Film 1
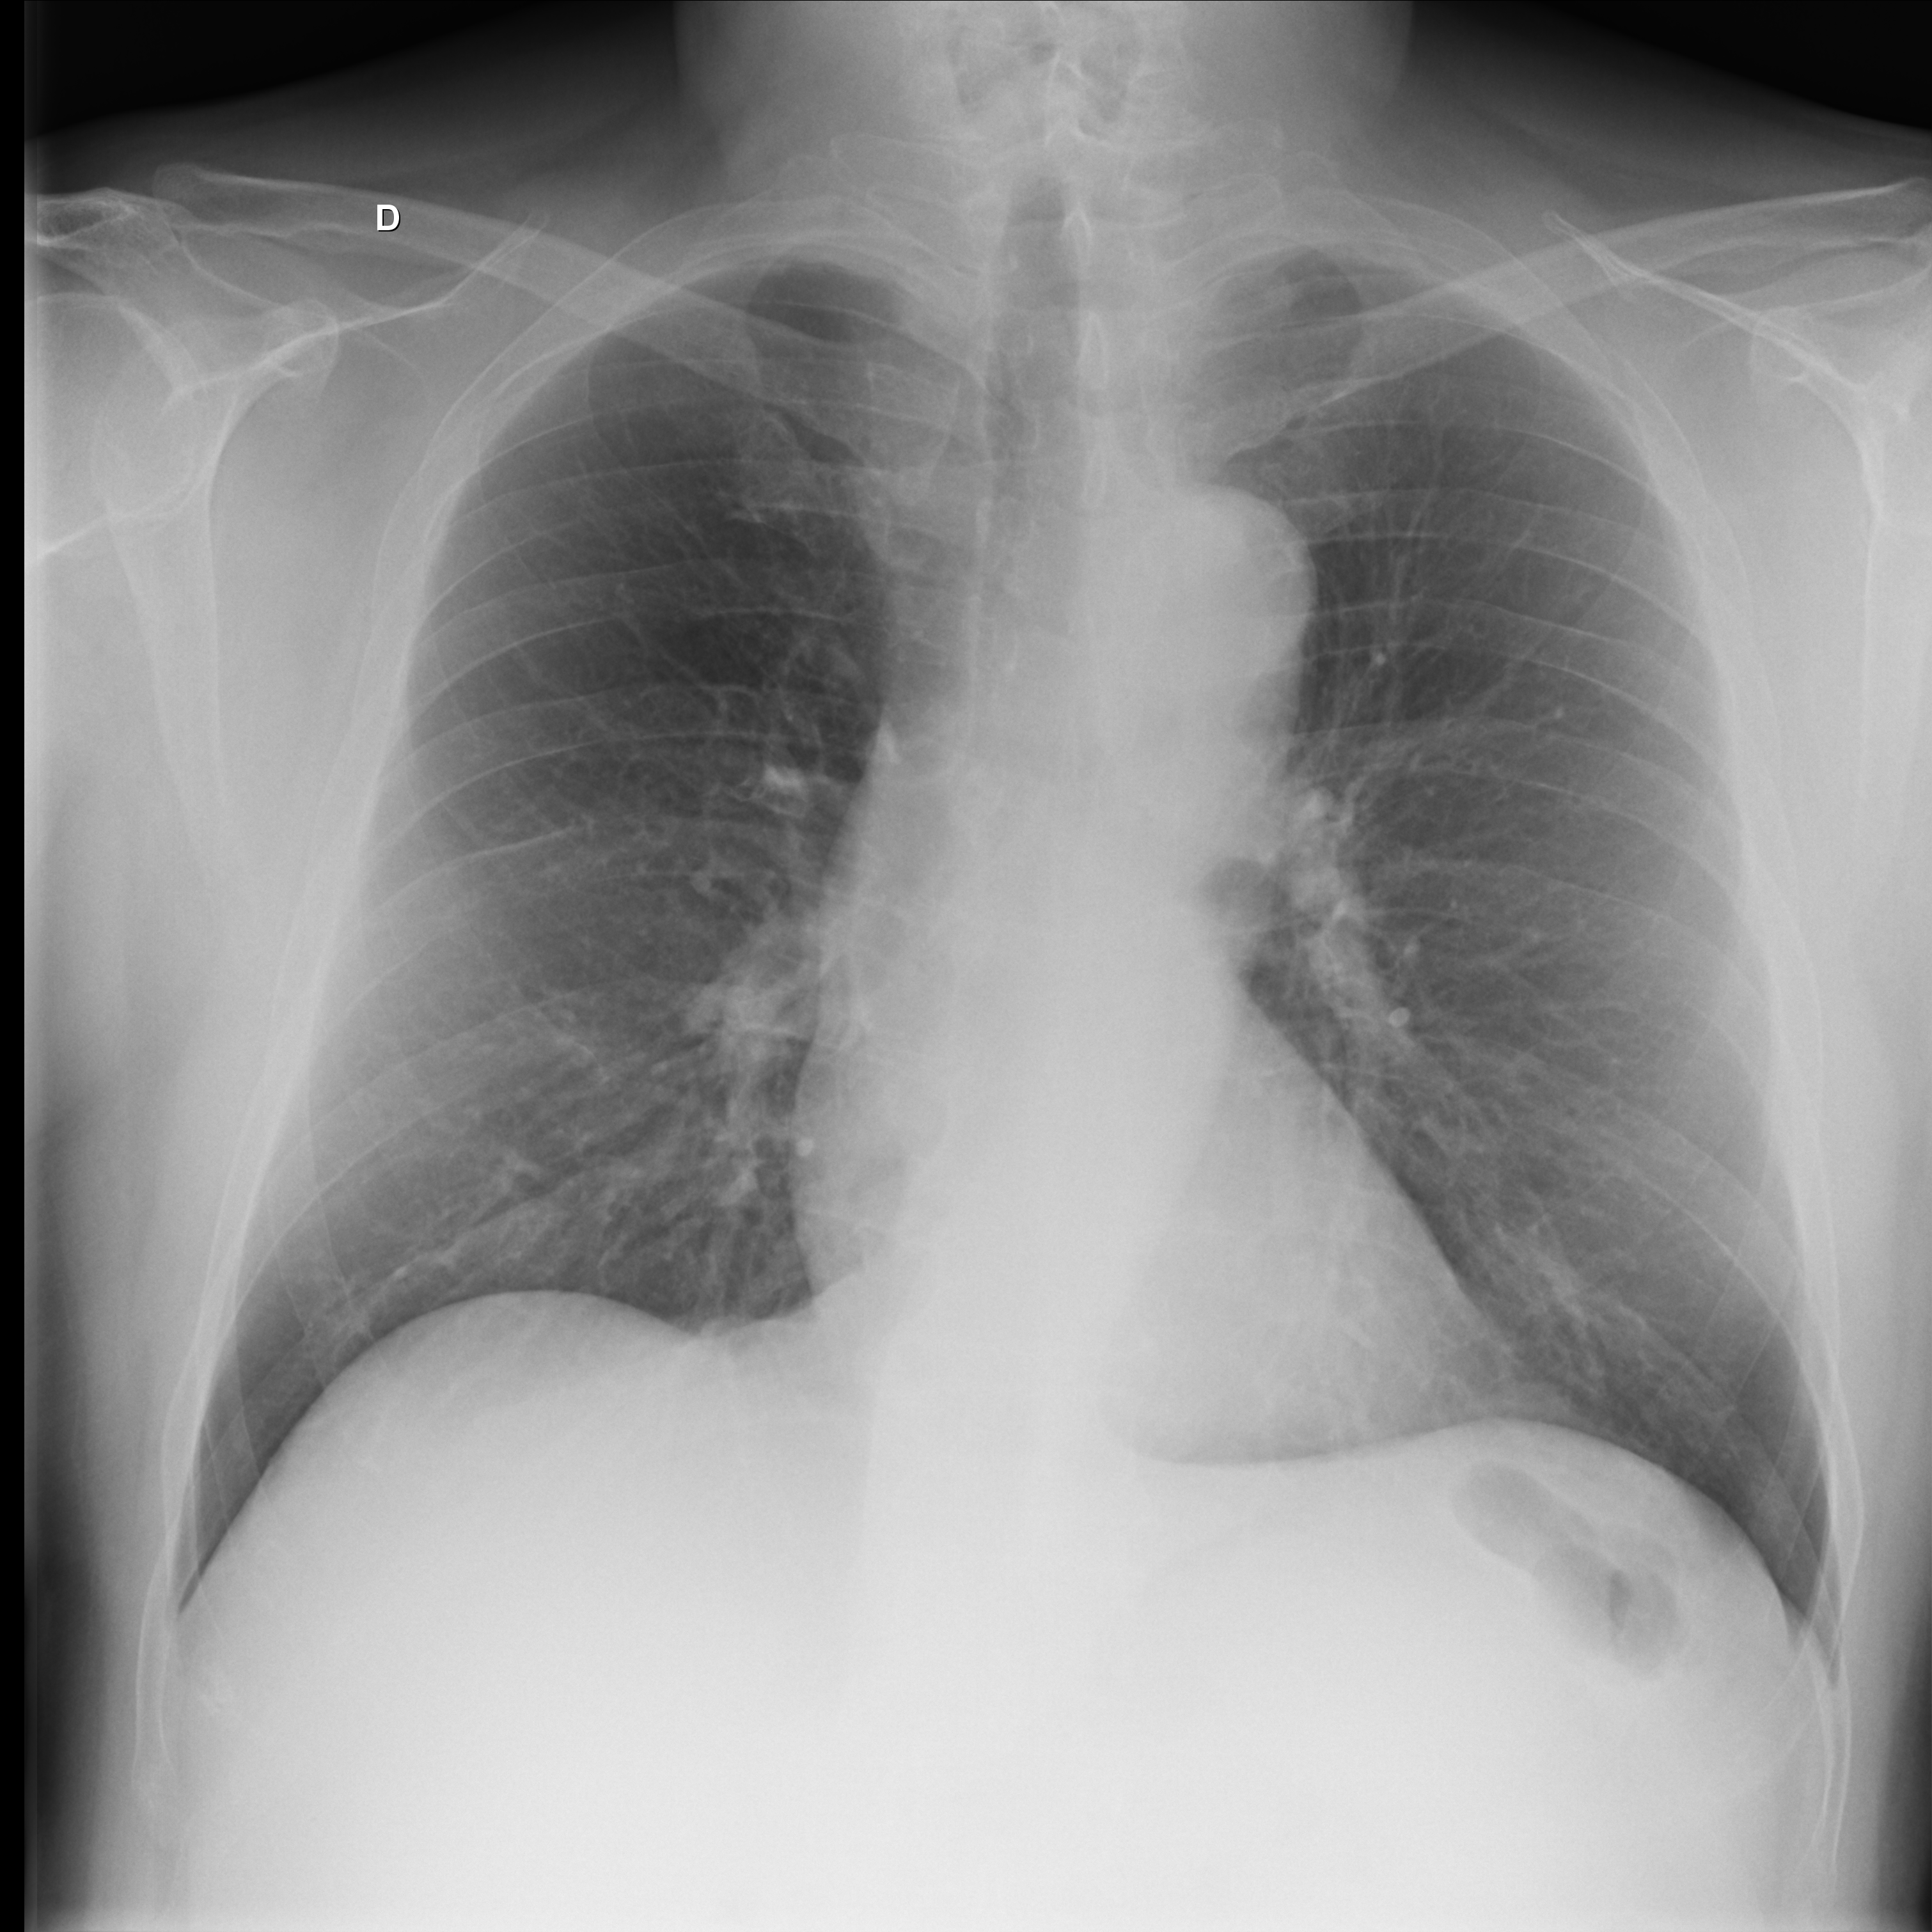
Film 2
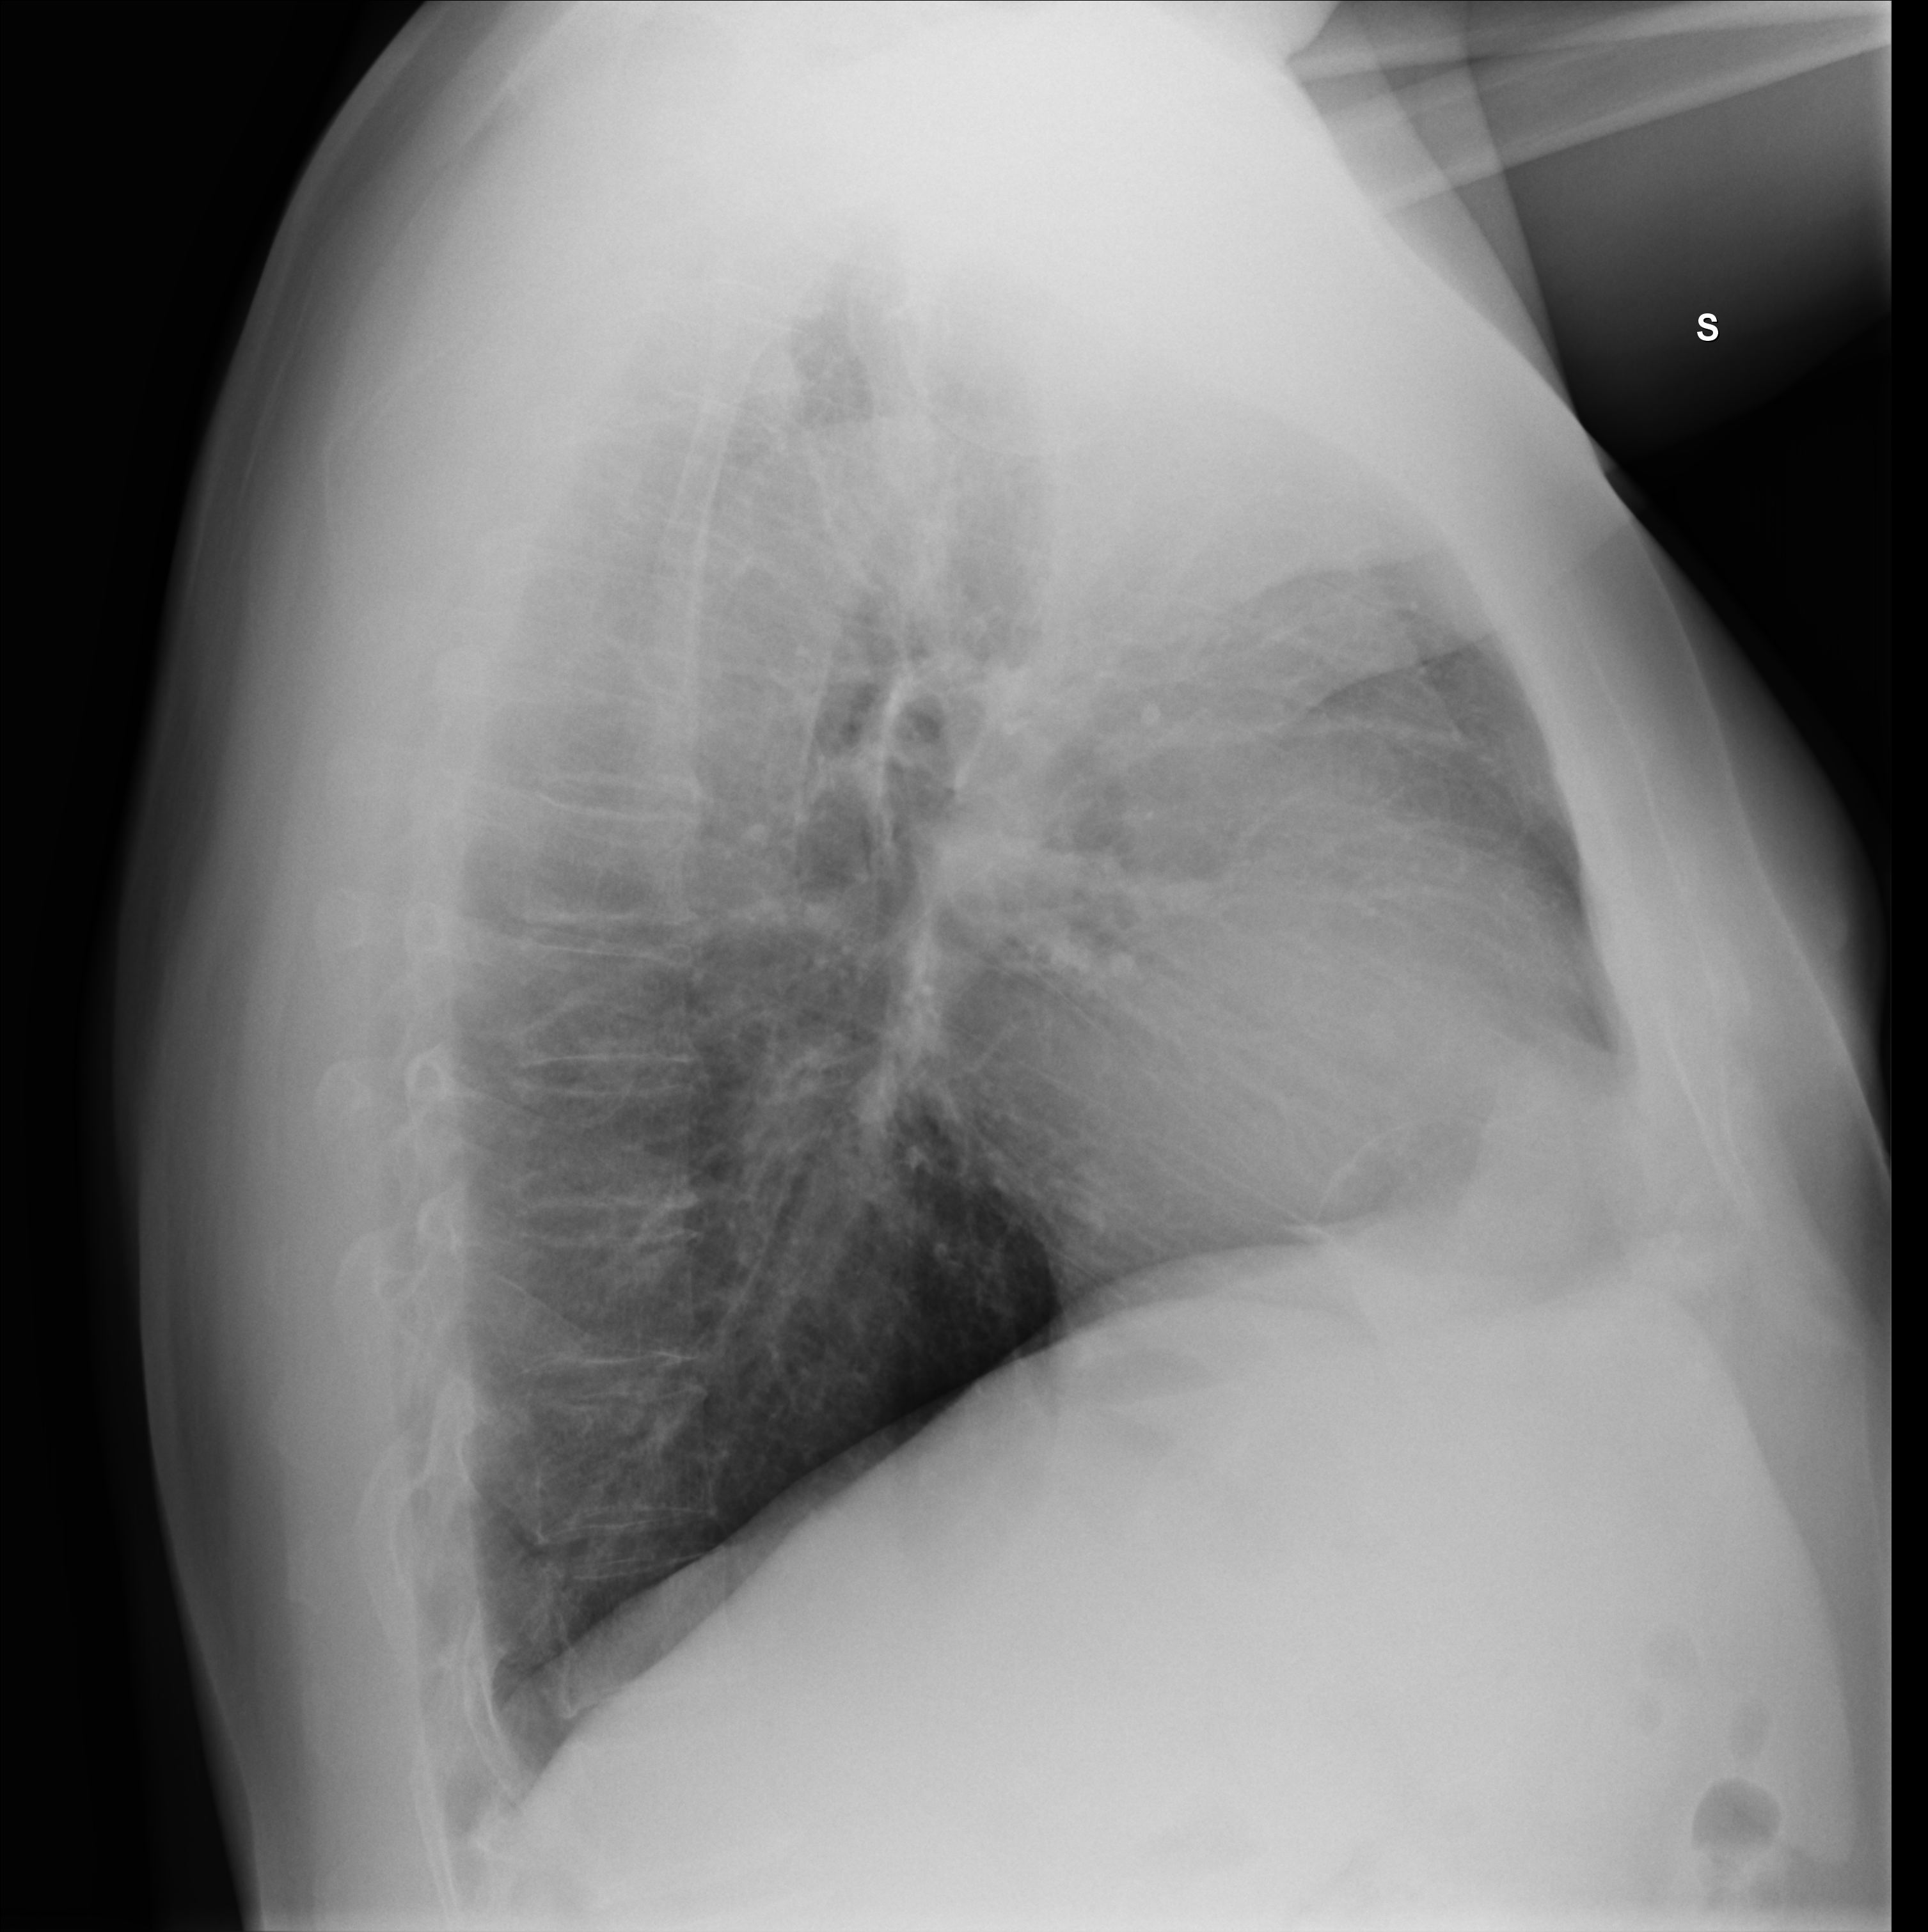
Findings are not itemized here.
{
  "exam": "chest radiograph",
  "projection": "PA (Film 1), lateral (Film 2)",
  "covid19_swab": "negative",
  "recorded_assessment": "no apparent lung pathology"
}